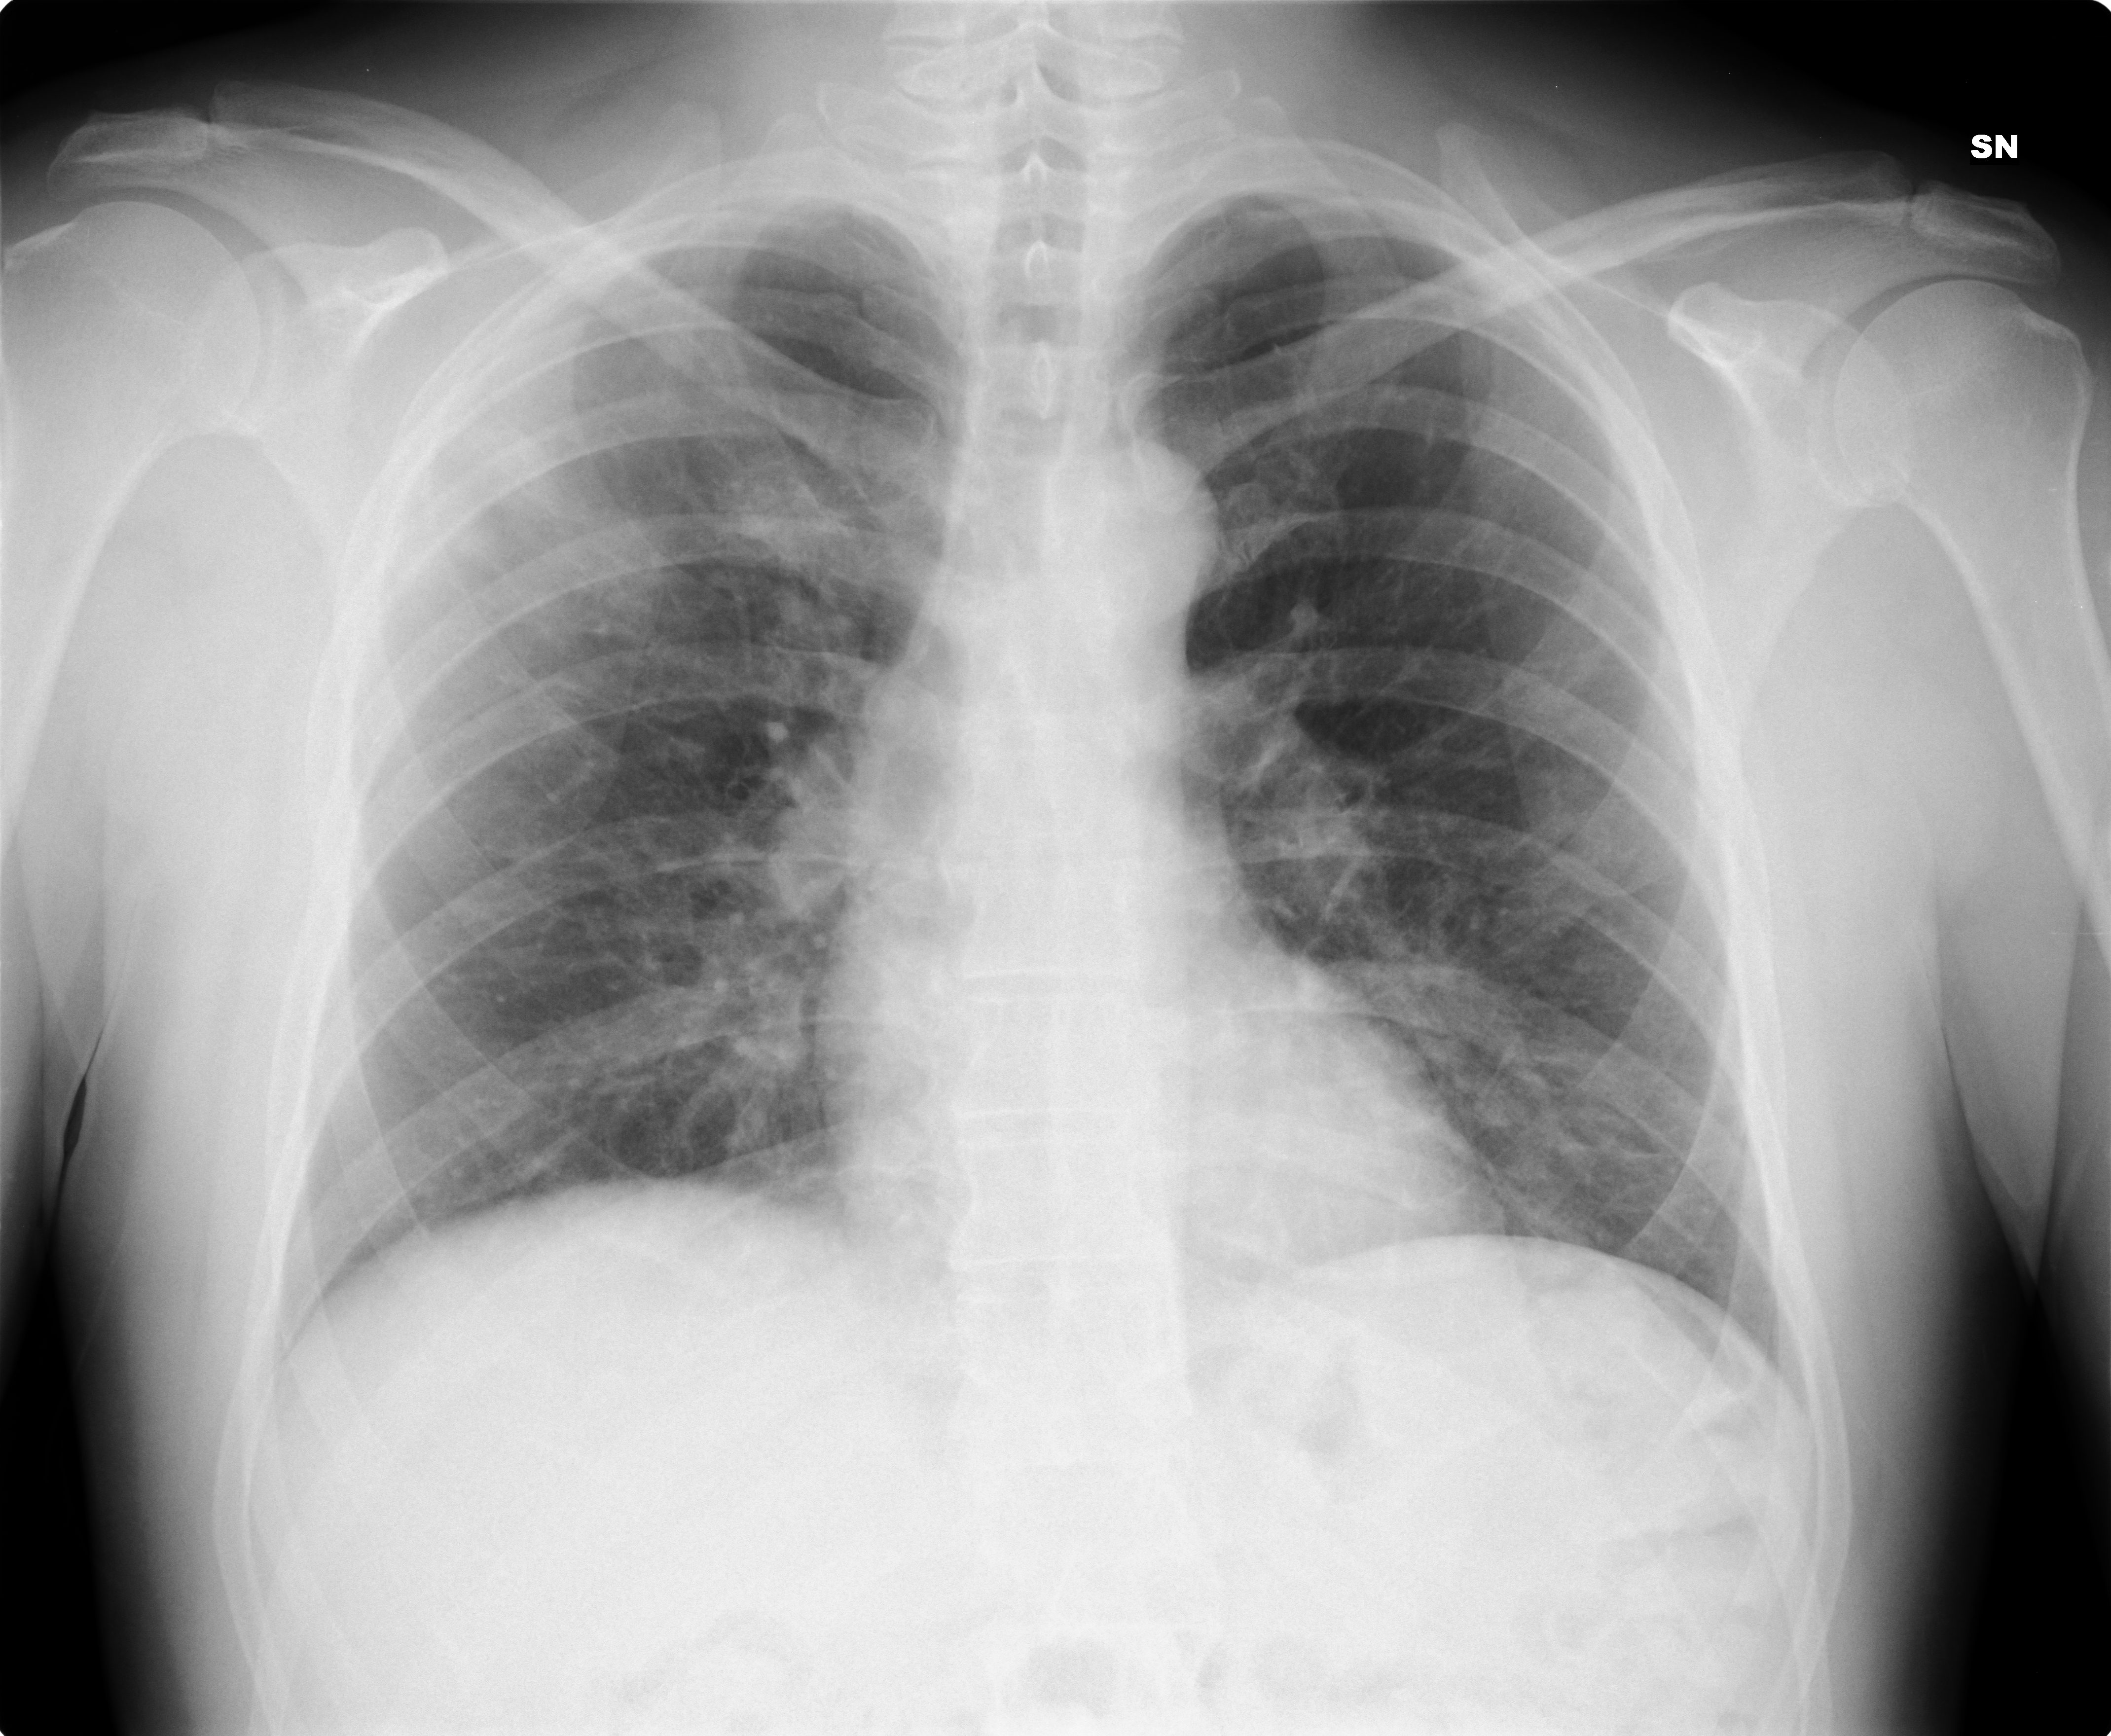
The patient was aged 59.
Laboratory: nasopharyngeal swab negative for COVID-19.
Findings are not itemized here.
Study: chest X-ray
Patient sex: male
Radiologists' label: radiological finding recorded